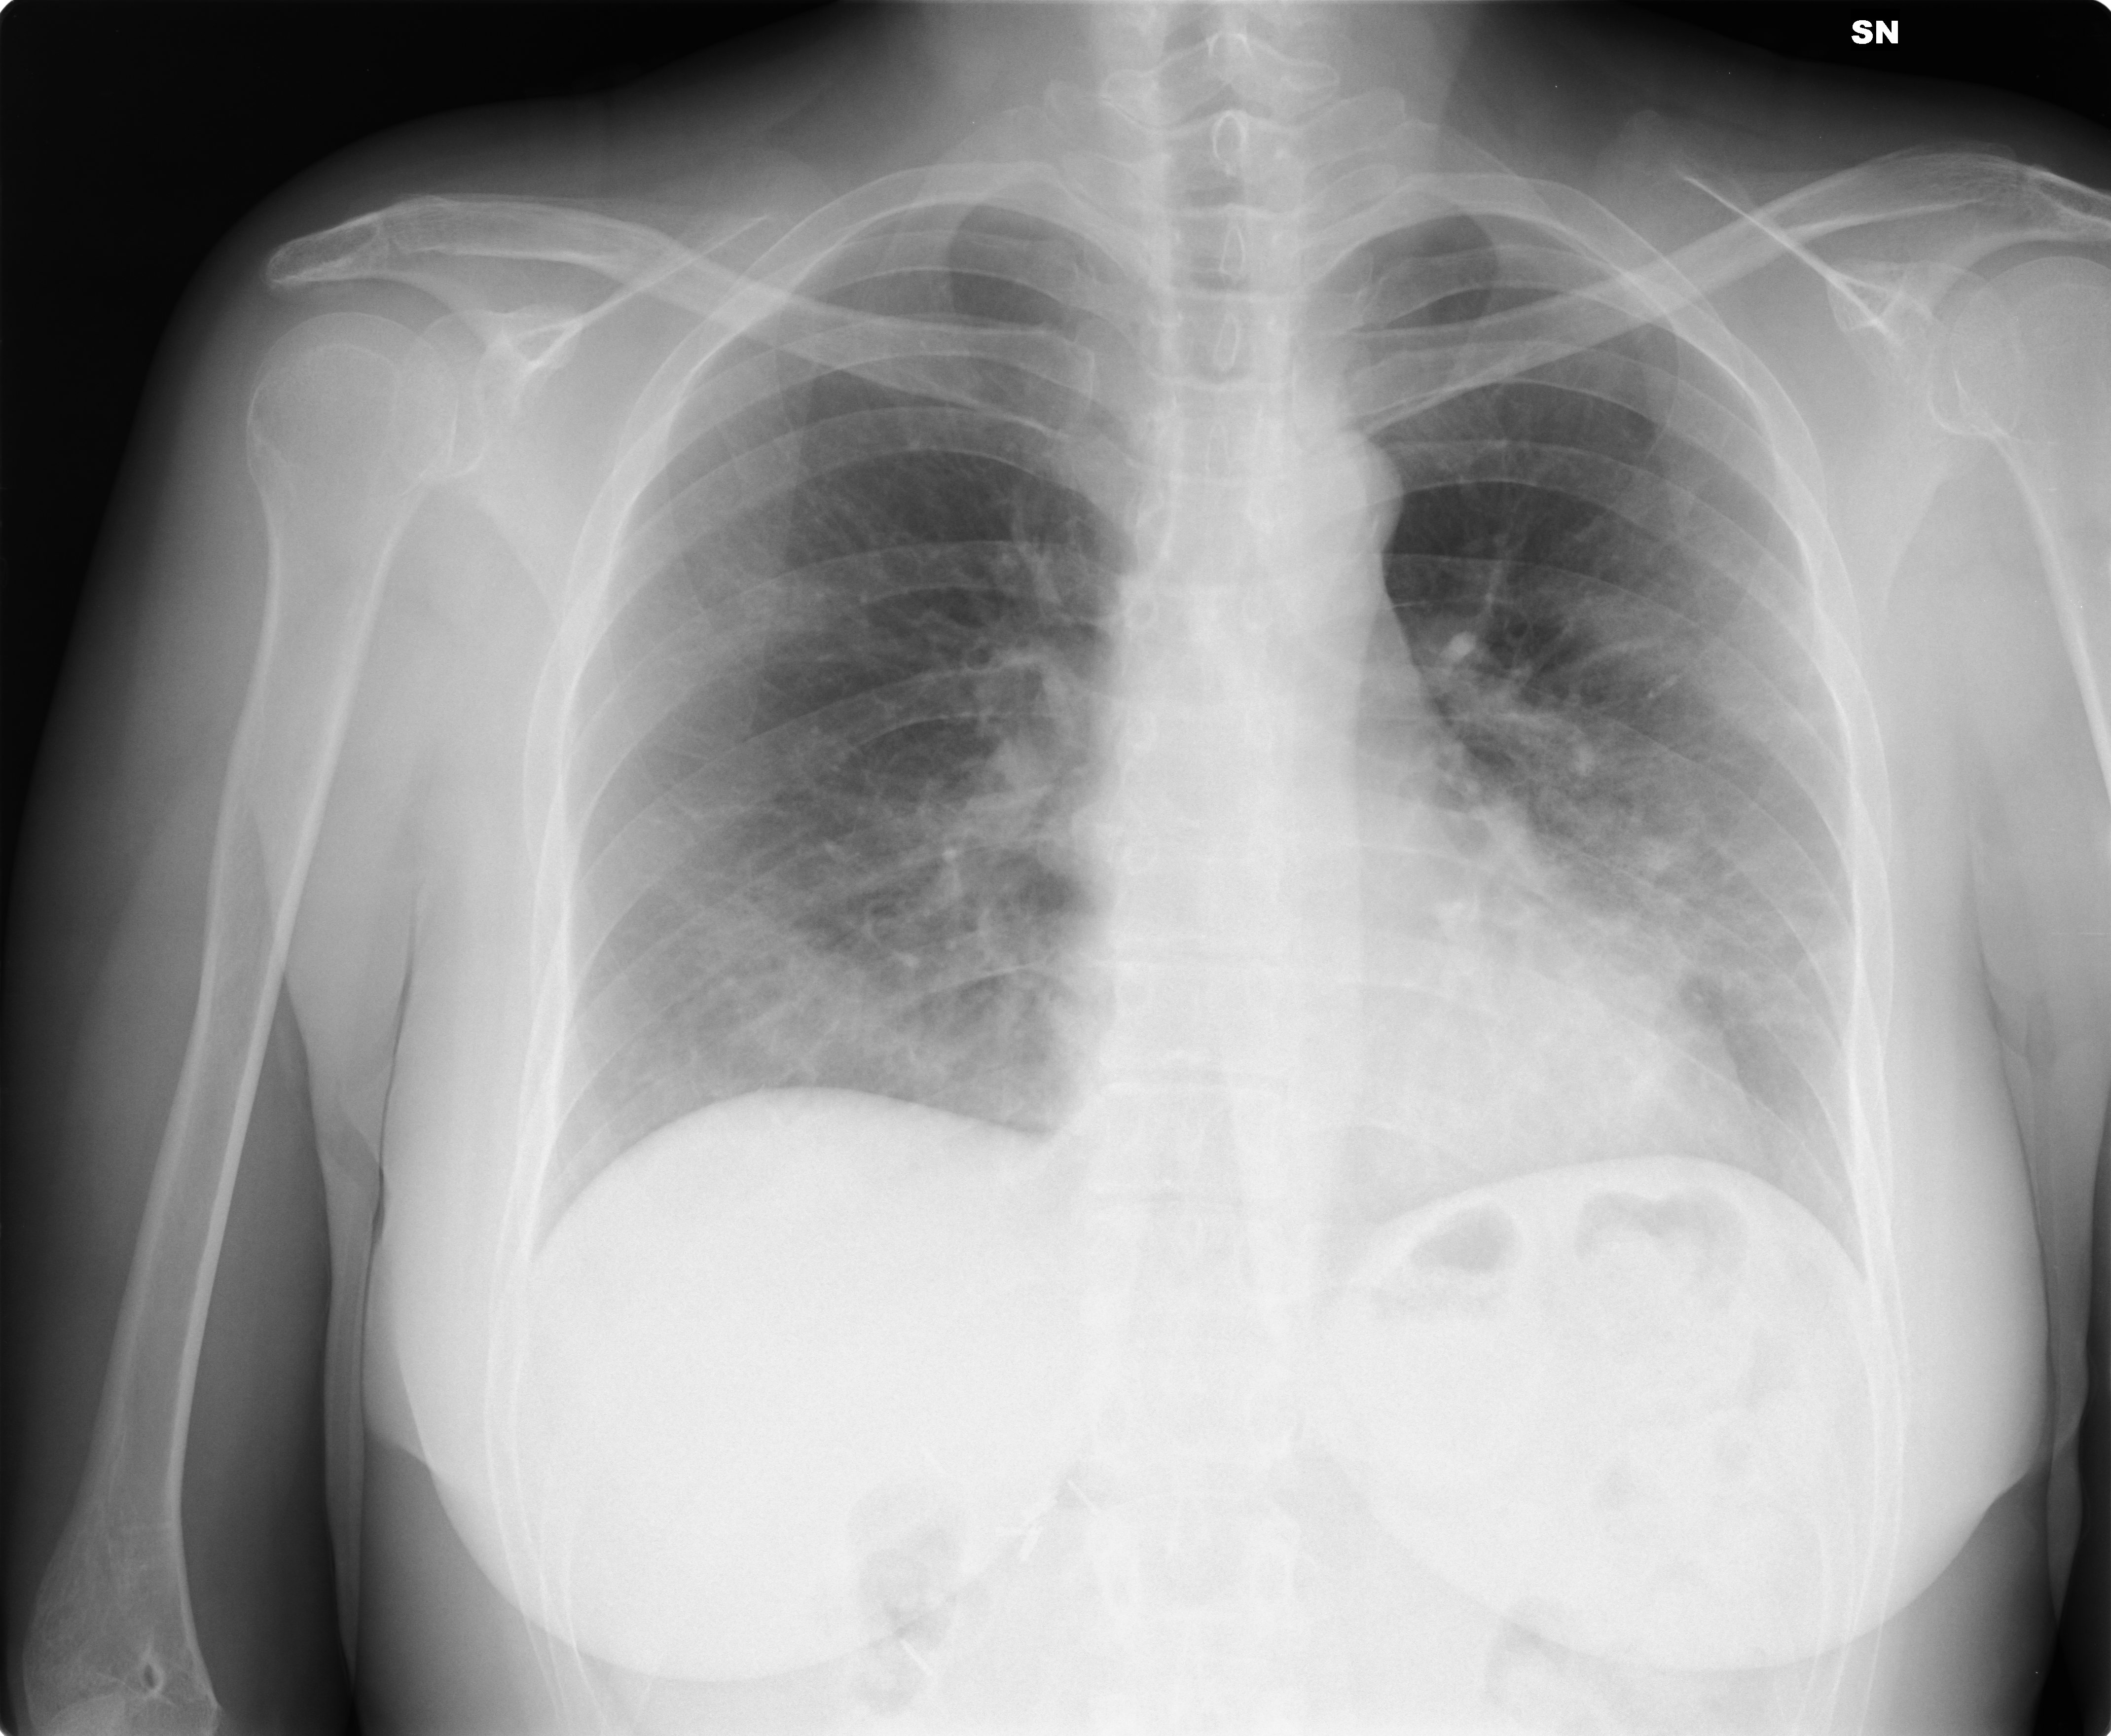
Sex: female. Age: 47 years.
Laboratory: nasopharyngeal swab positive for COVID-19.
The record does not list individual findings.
Plain film of the chest.
A radiological abnormality was recorded on review by radiologists.